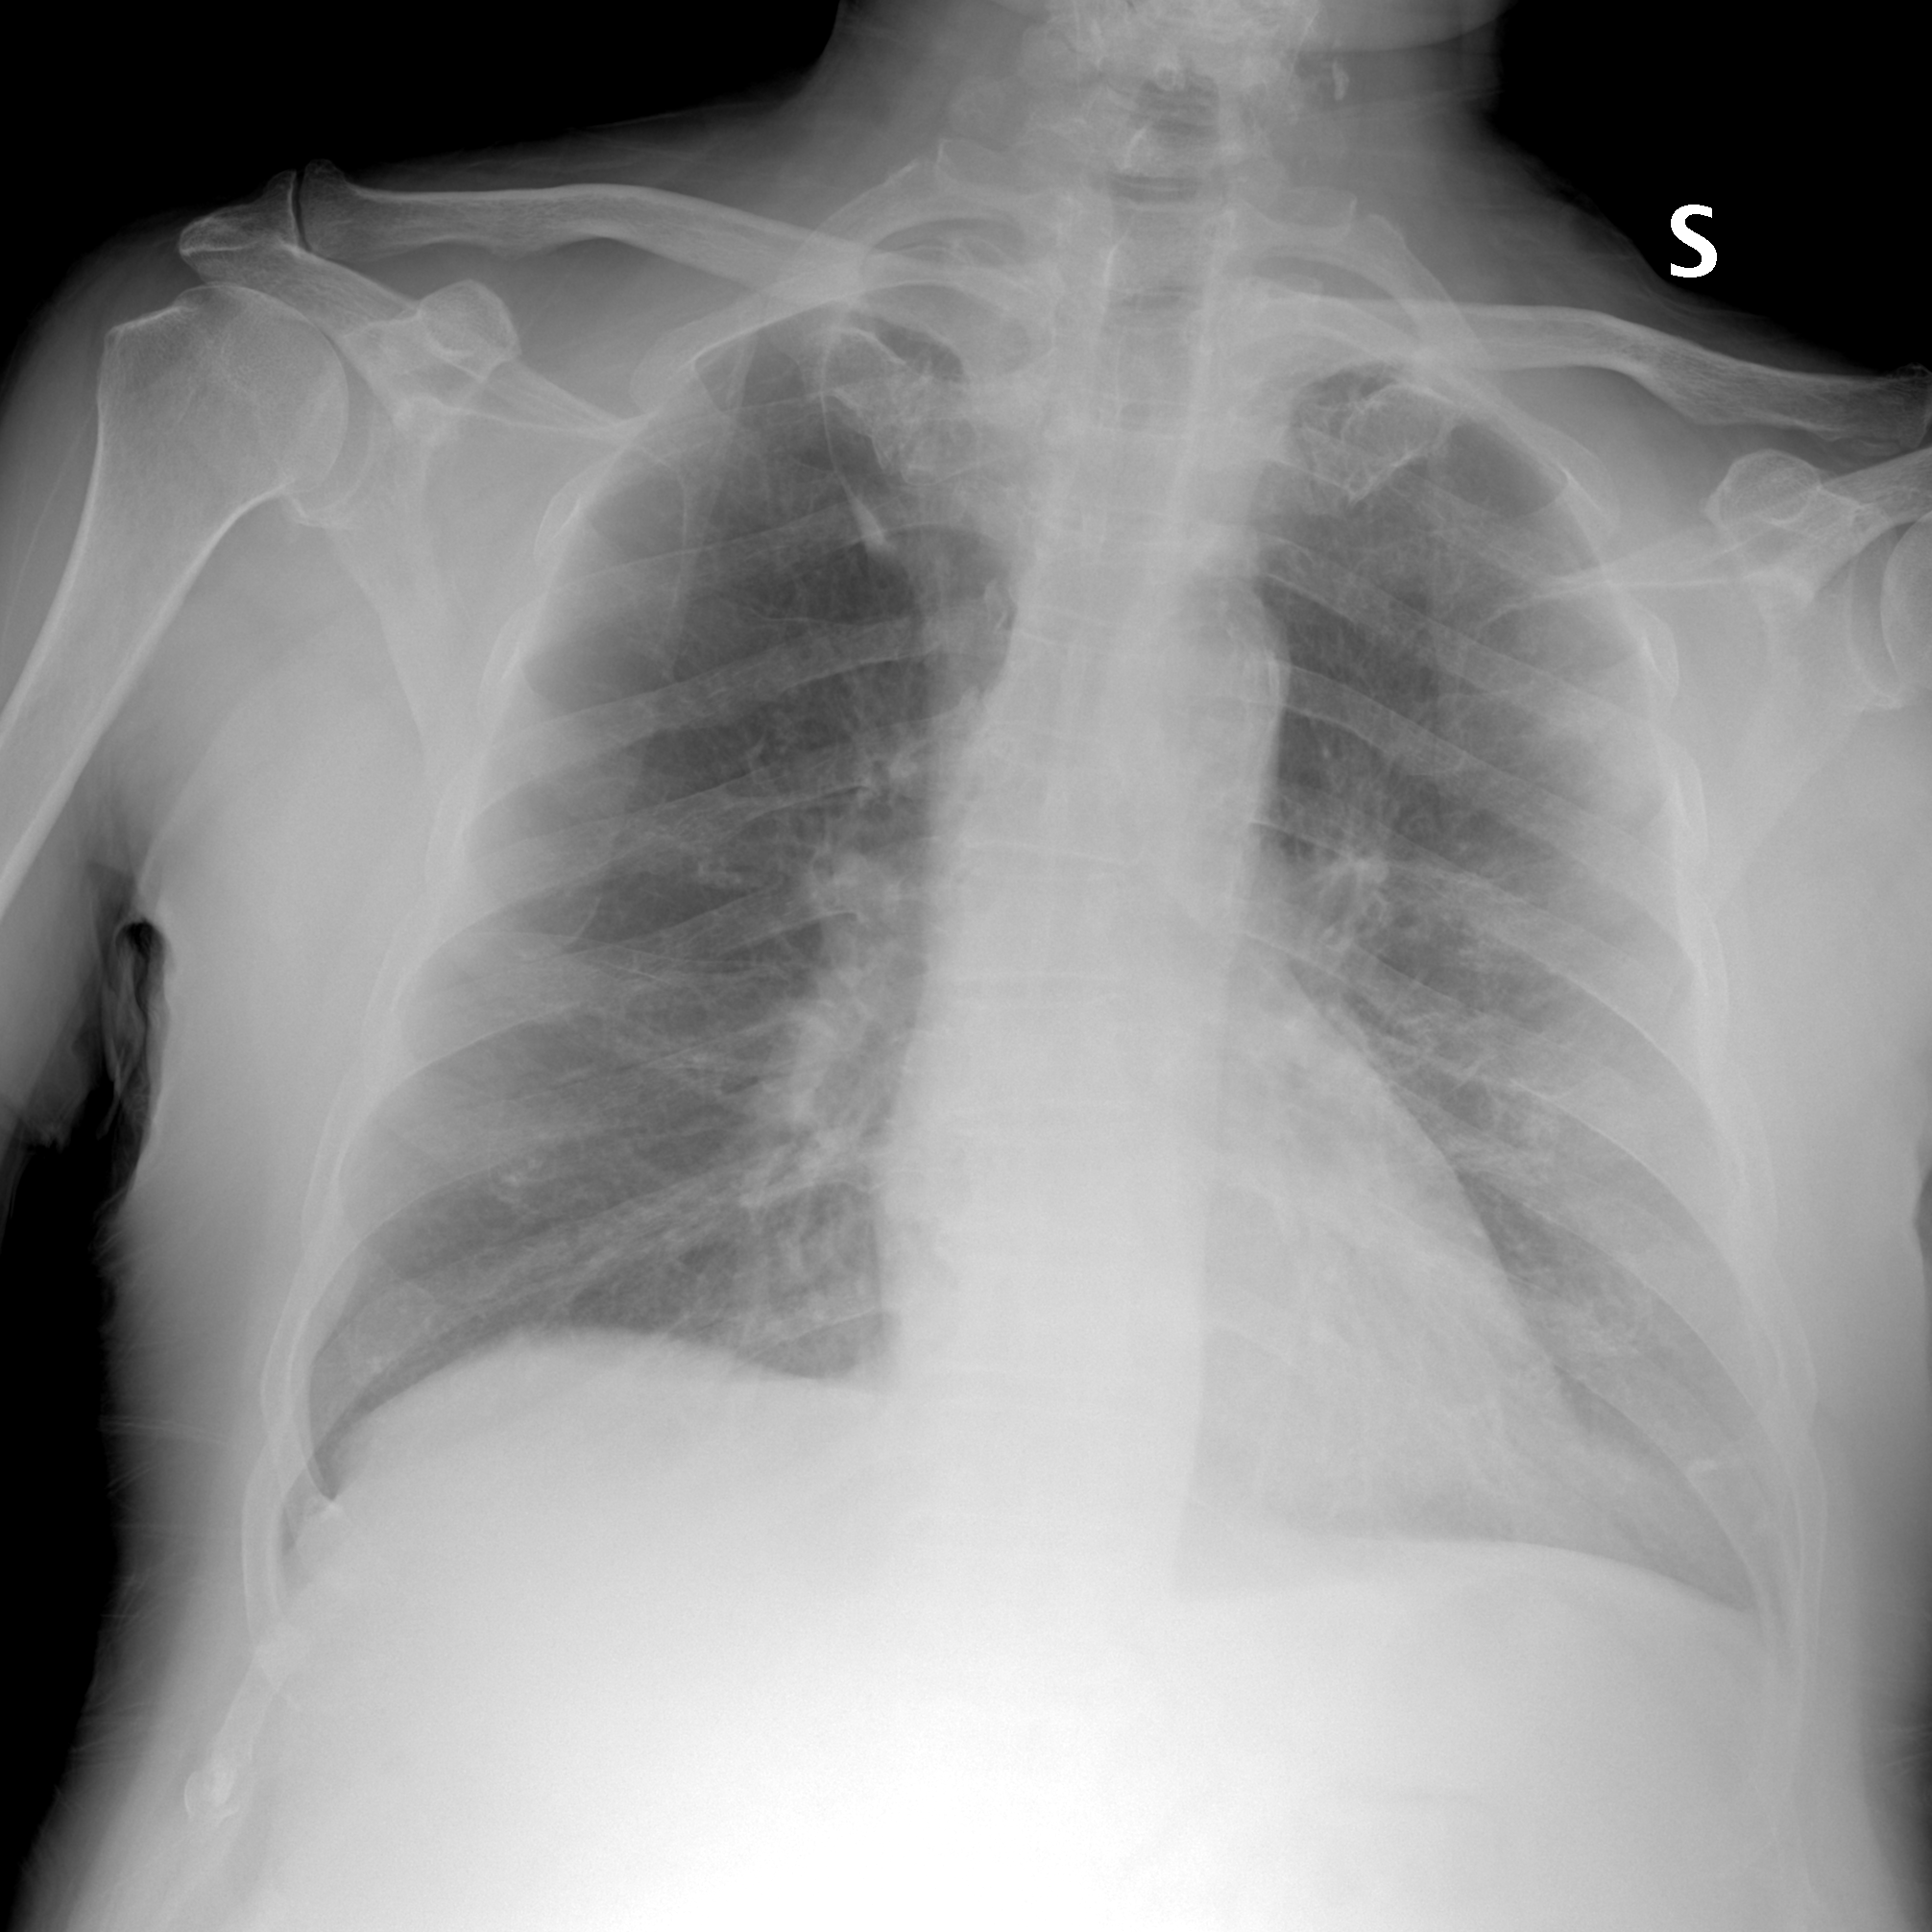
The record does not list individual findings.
Chest X-ray, AP (anteroposterior) projection.
LABORATORY (SARS-CoV-2, nasopharyngeal swab):
Positive (virus detected).